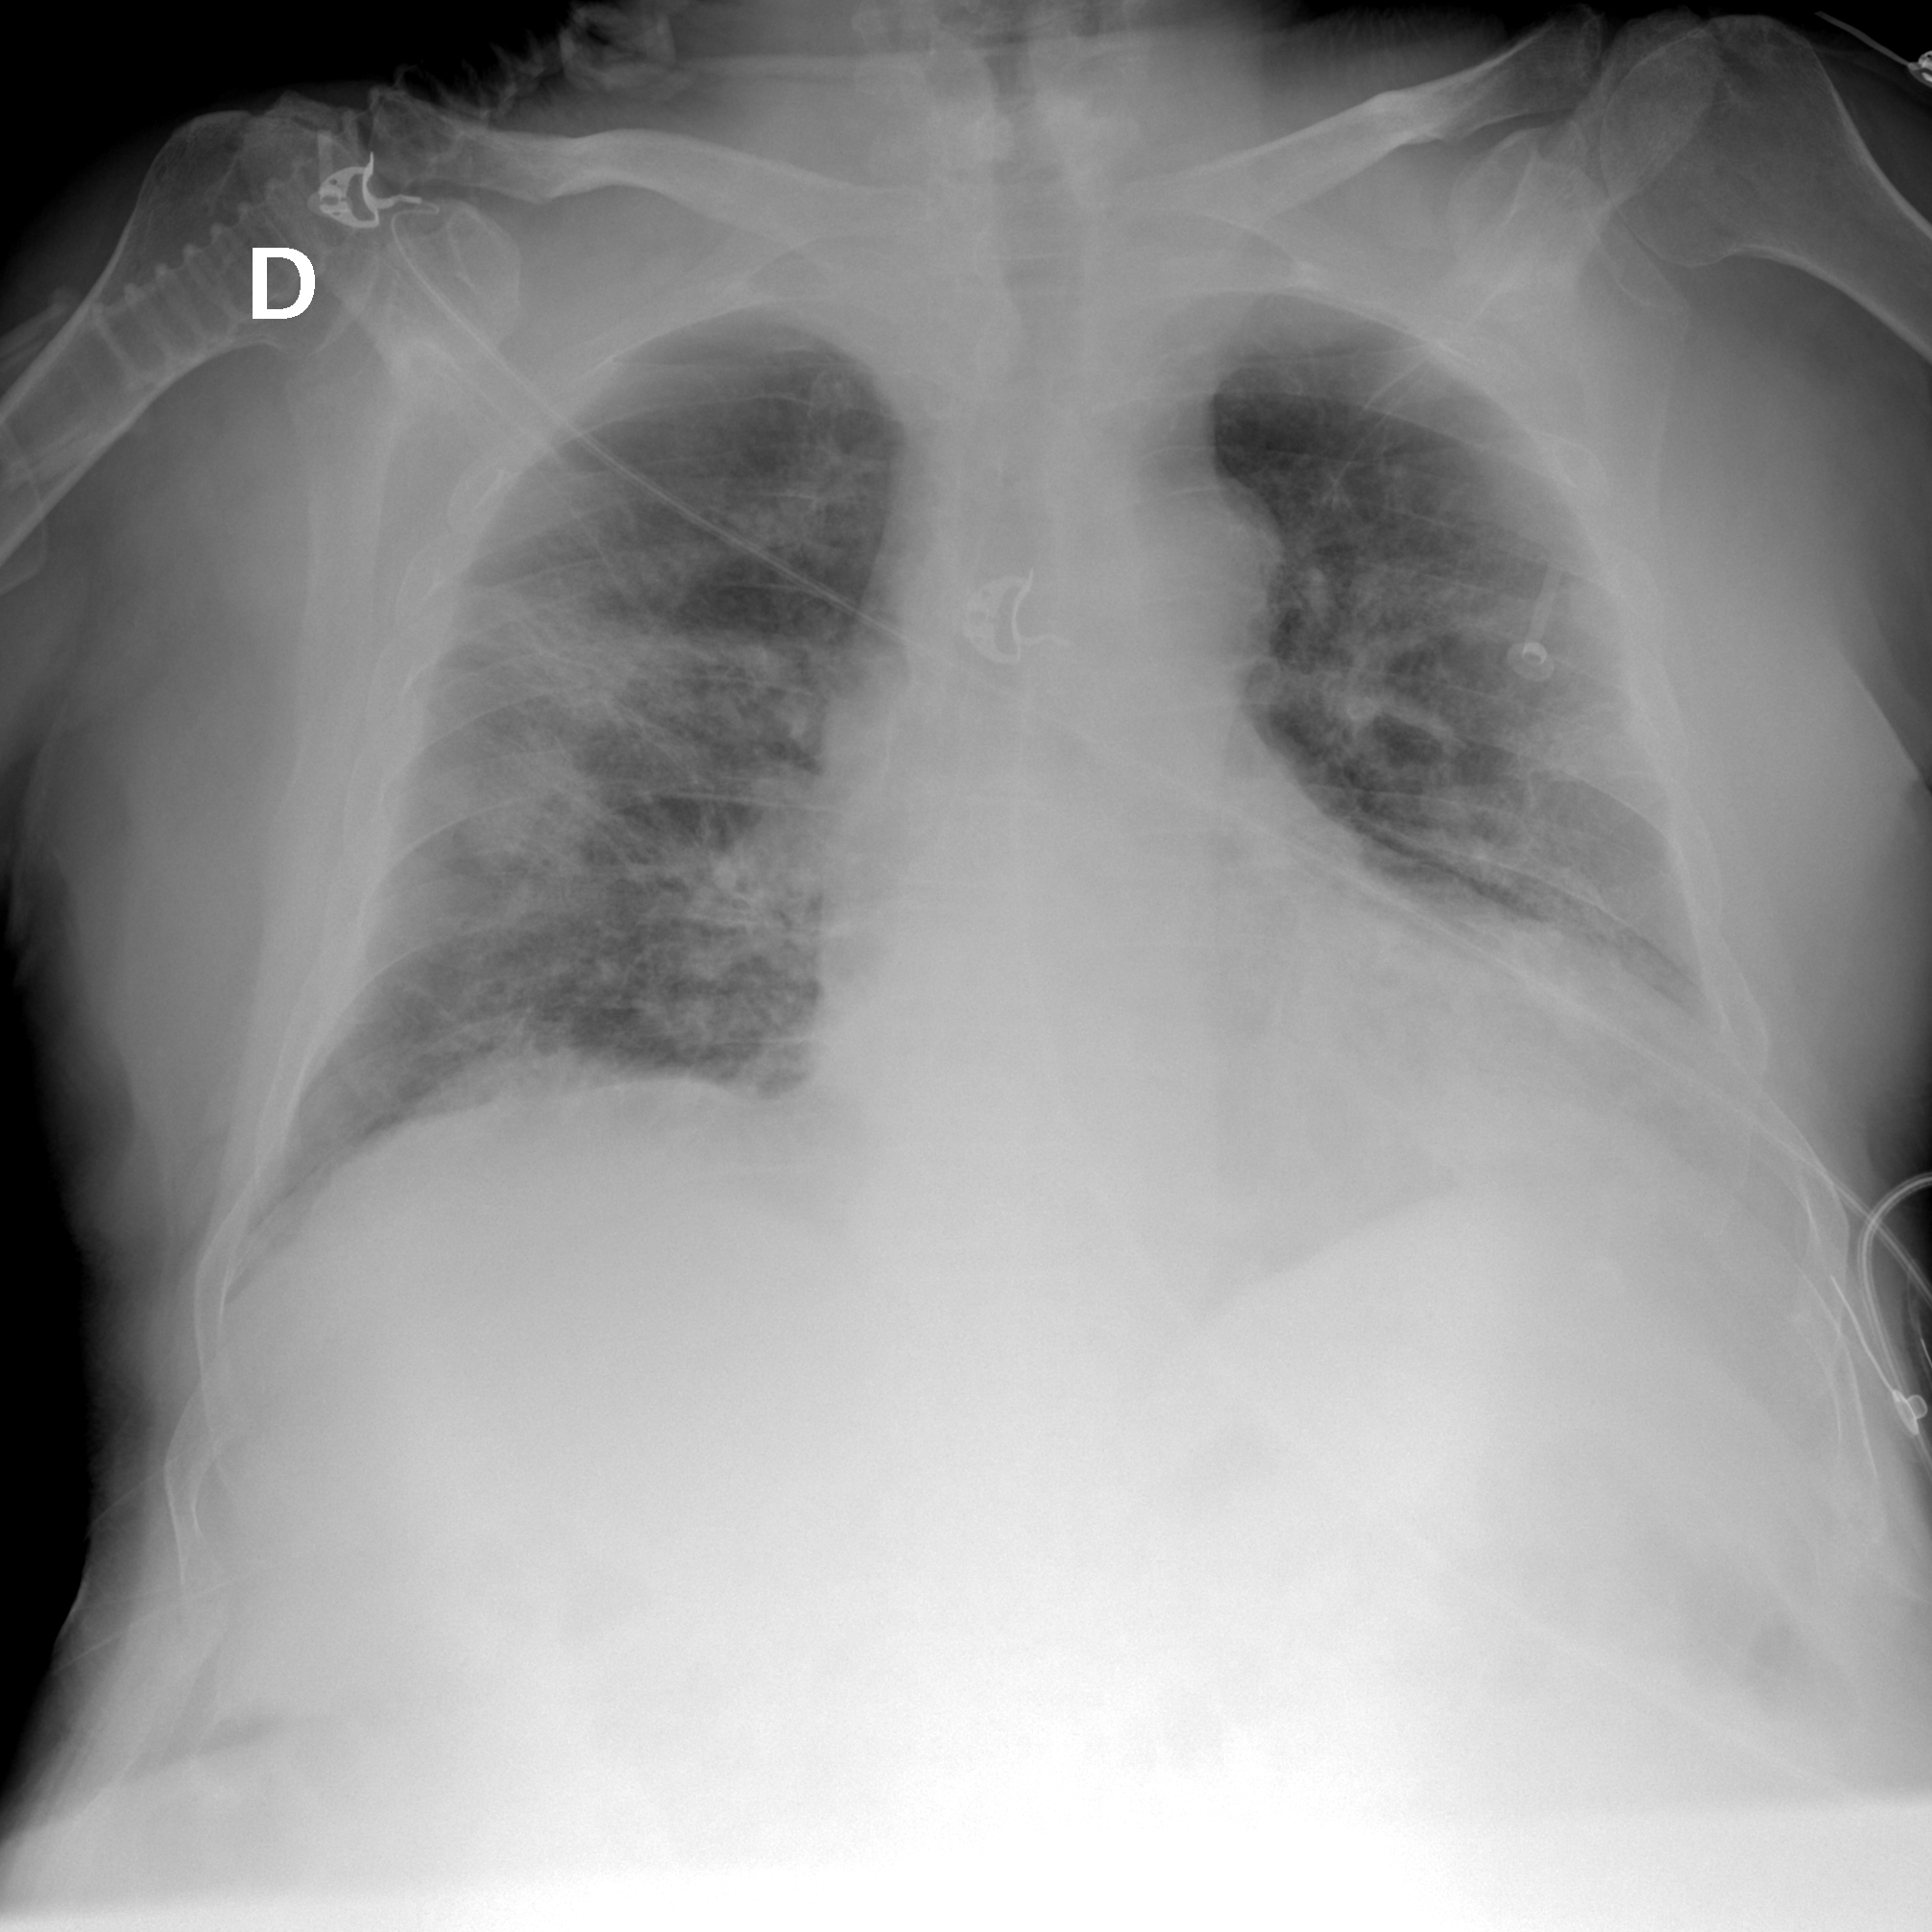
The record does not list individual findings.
CXR, anteroposterior (AP).
COVID-19 swab result:
Positive (virus detected).